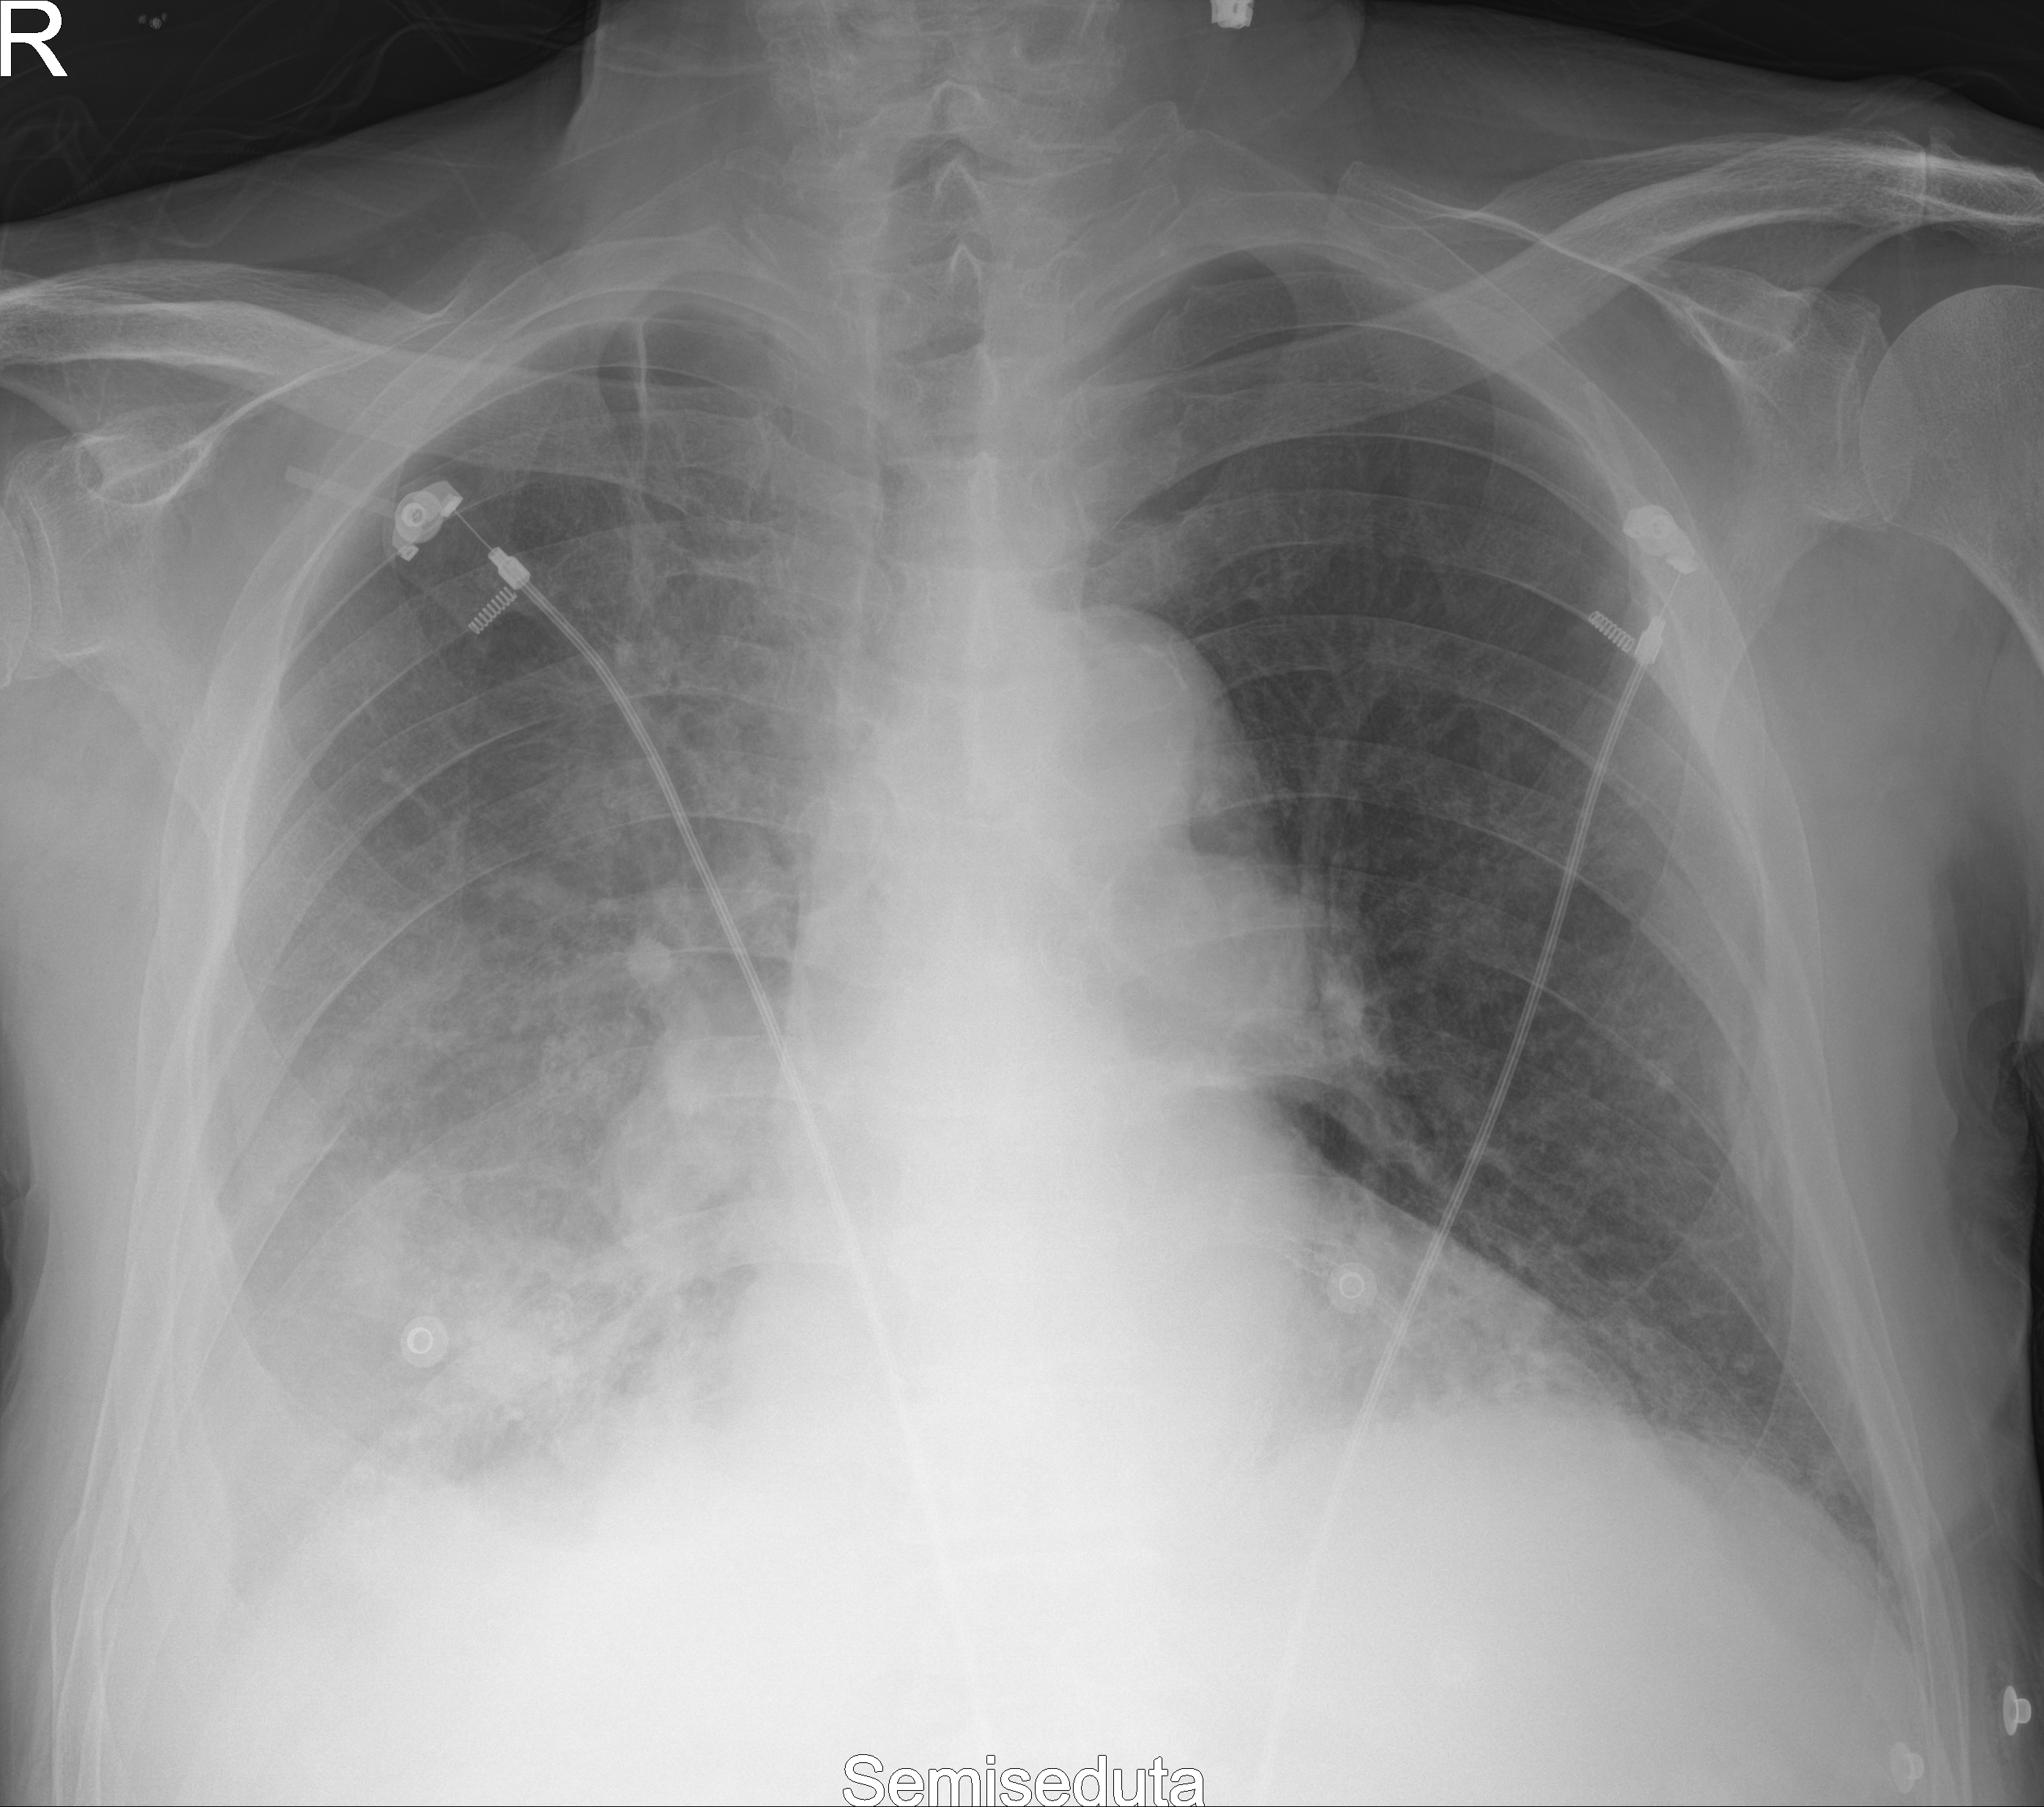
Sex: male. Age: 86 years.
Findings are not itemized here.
CXR, AP.
The nasopharyngeal swab was positive for SARS-CoV-2.